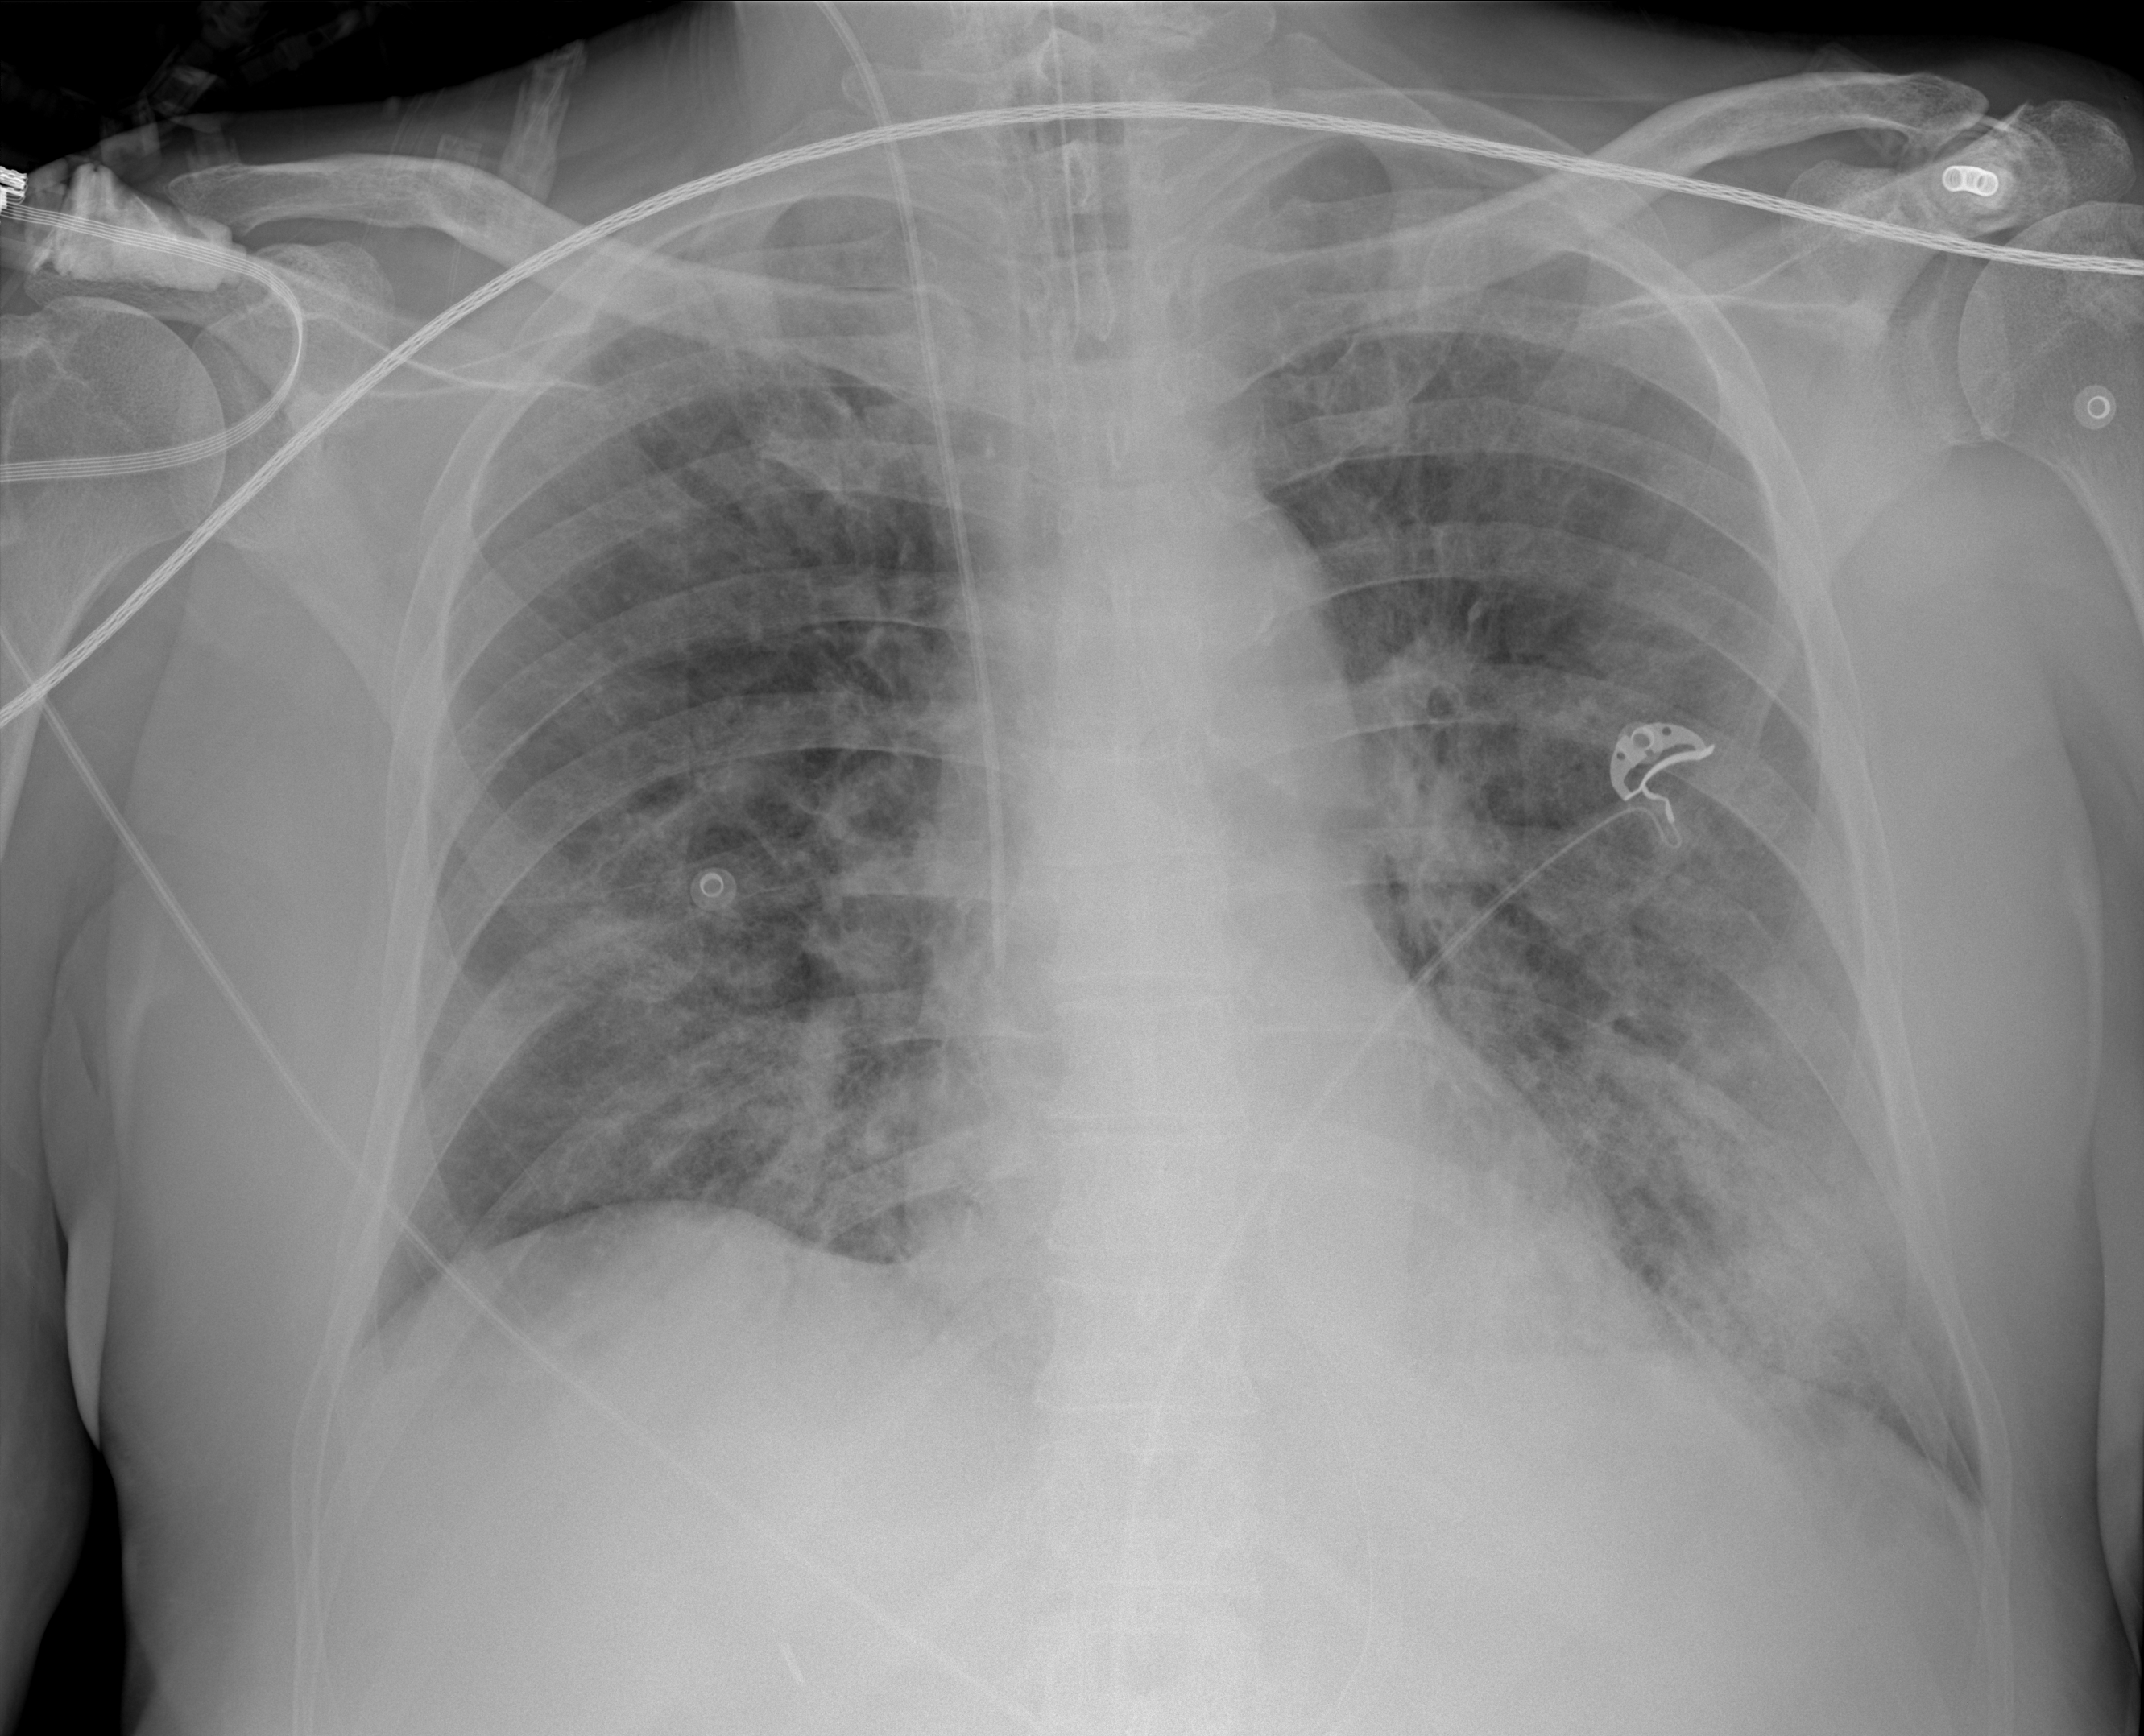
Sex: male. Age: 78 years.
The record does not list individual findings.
Radiograph of the thorax, AP projection.
Laboratory testing of a nasopharyngeal swab was positive for SARS-CoV-2.
A radiological abnormality was recorded on review by radiologists.